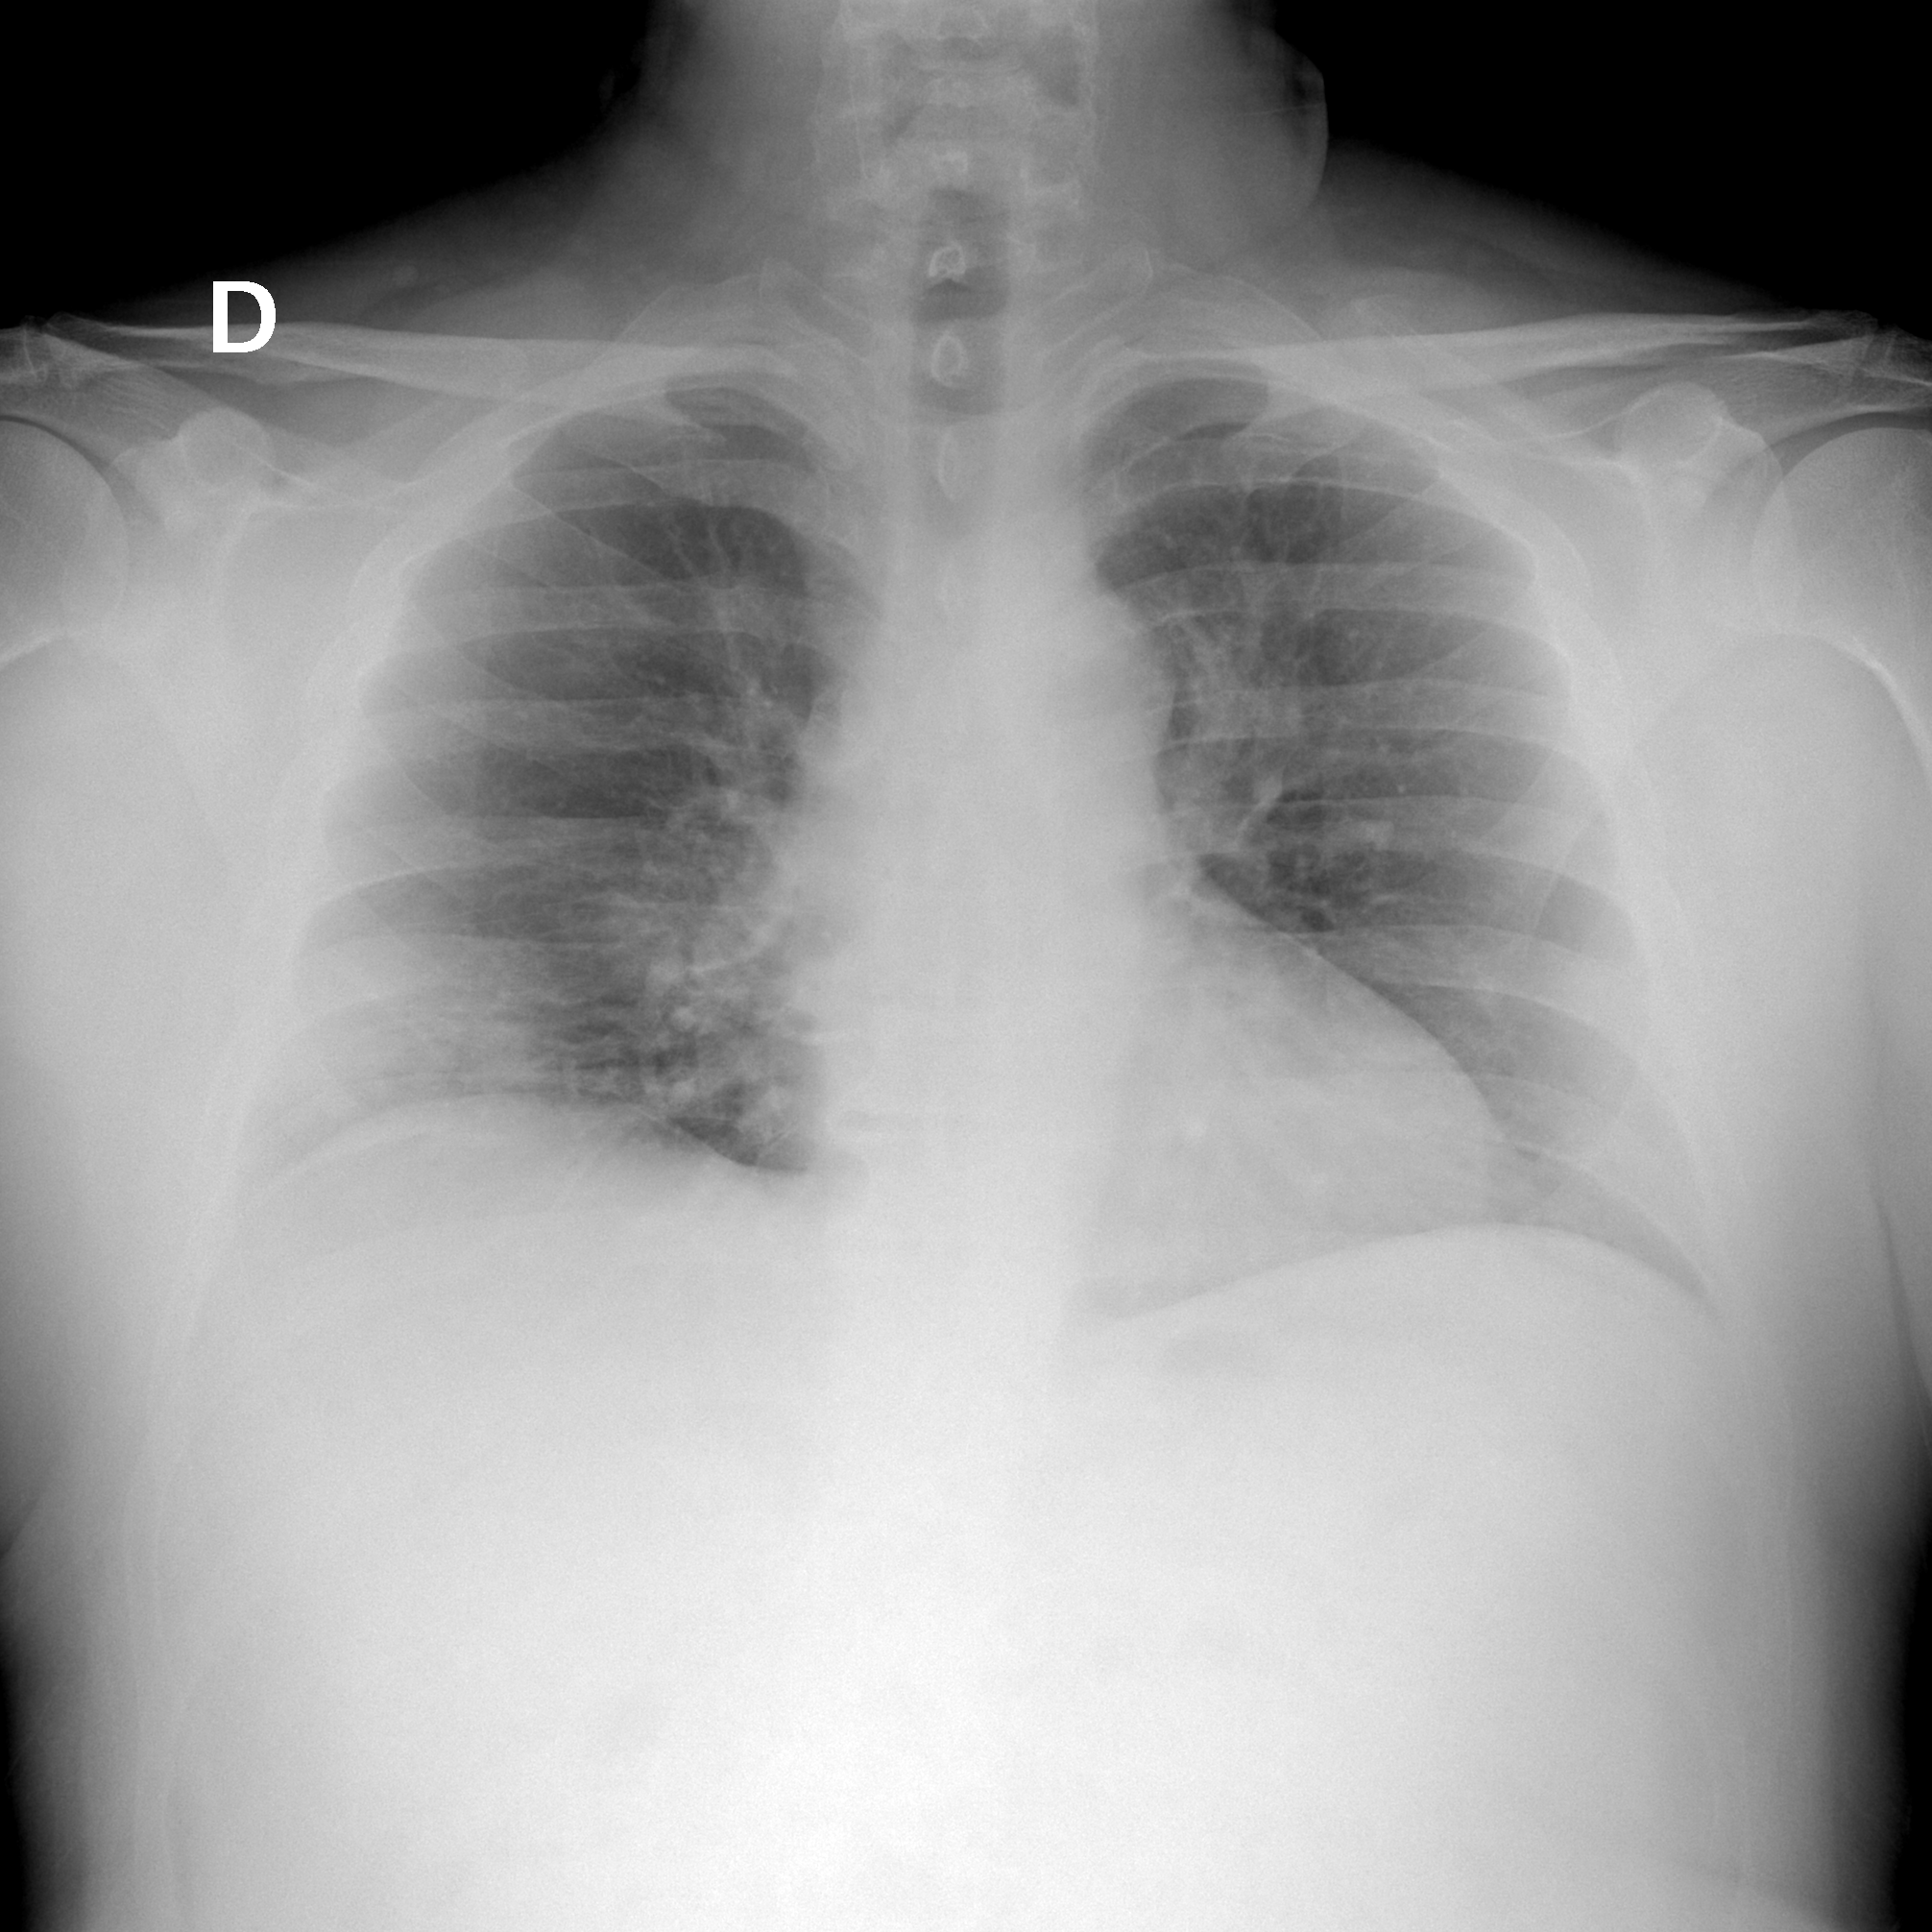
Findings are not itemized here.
Plain film of the chest, AP view.
The nasopharyngeal swab was positive for SARS-CoV-2.